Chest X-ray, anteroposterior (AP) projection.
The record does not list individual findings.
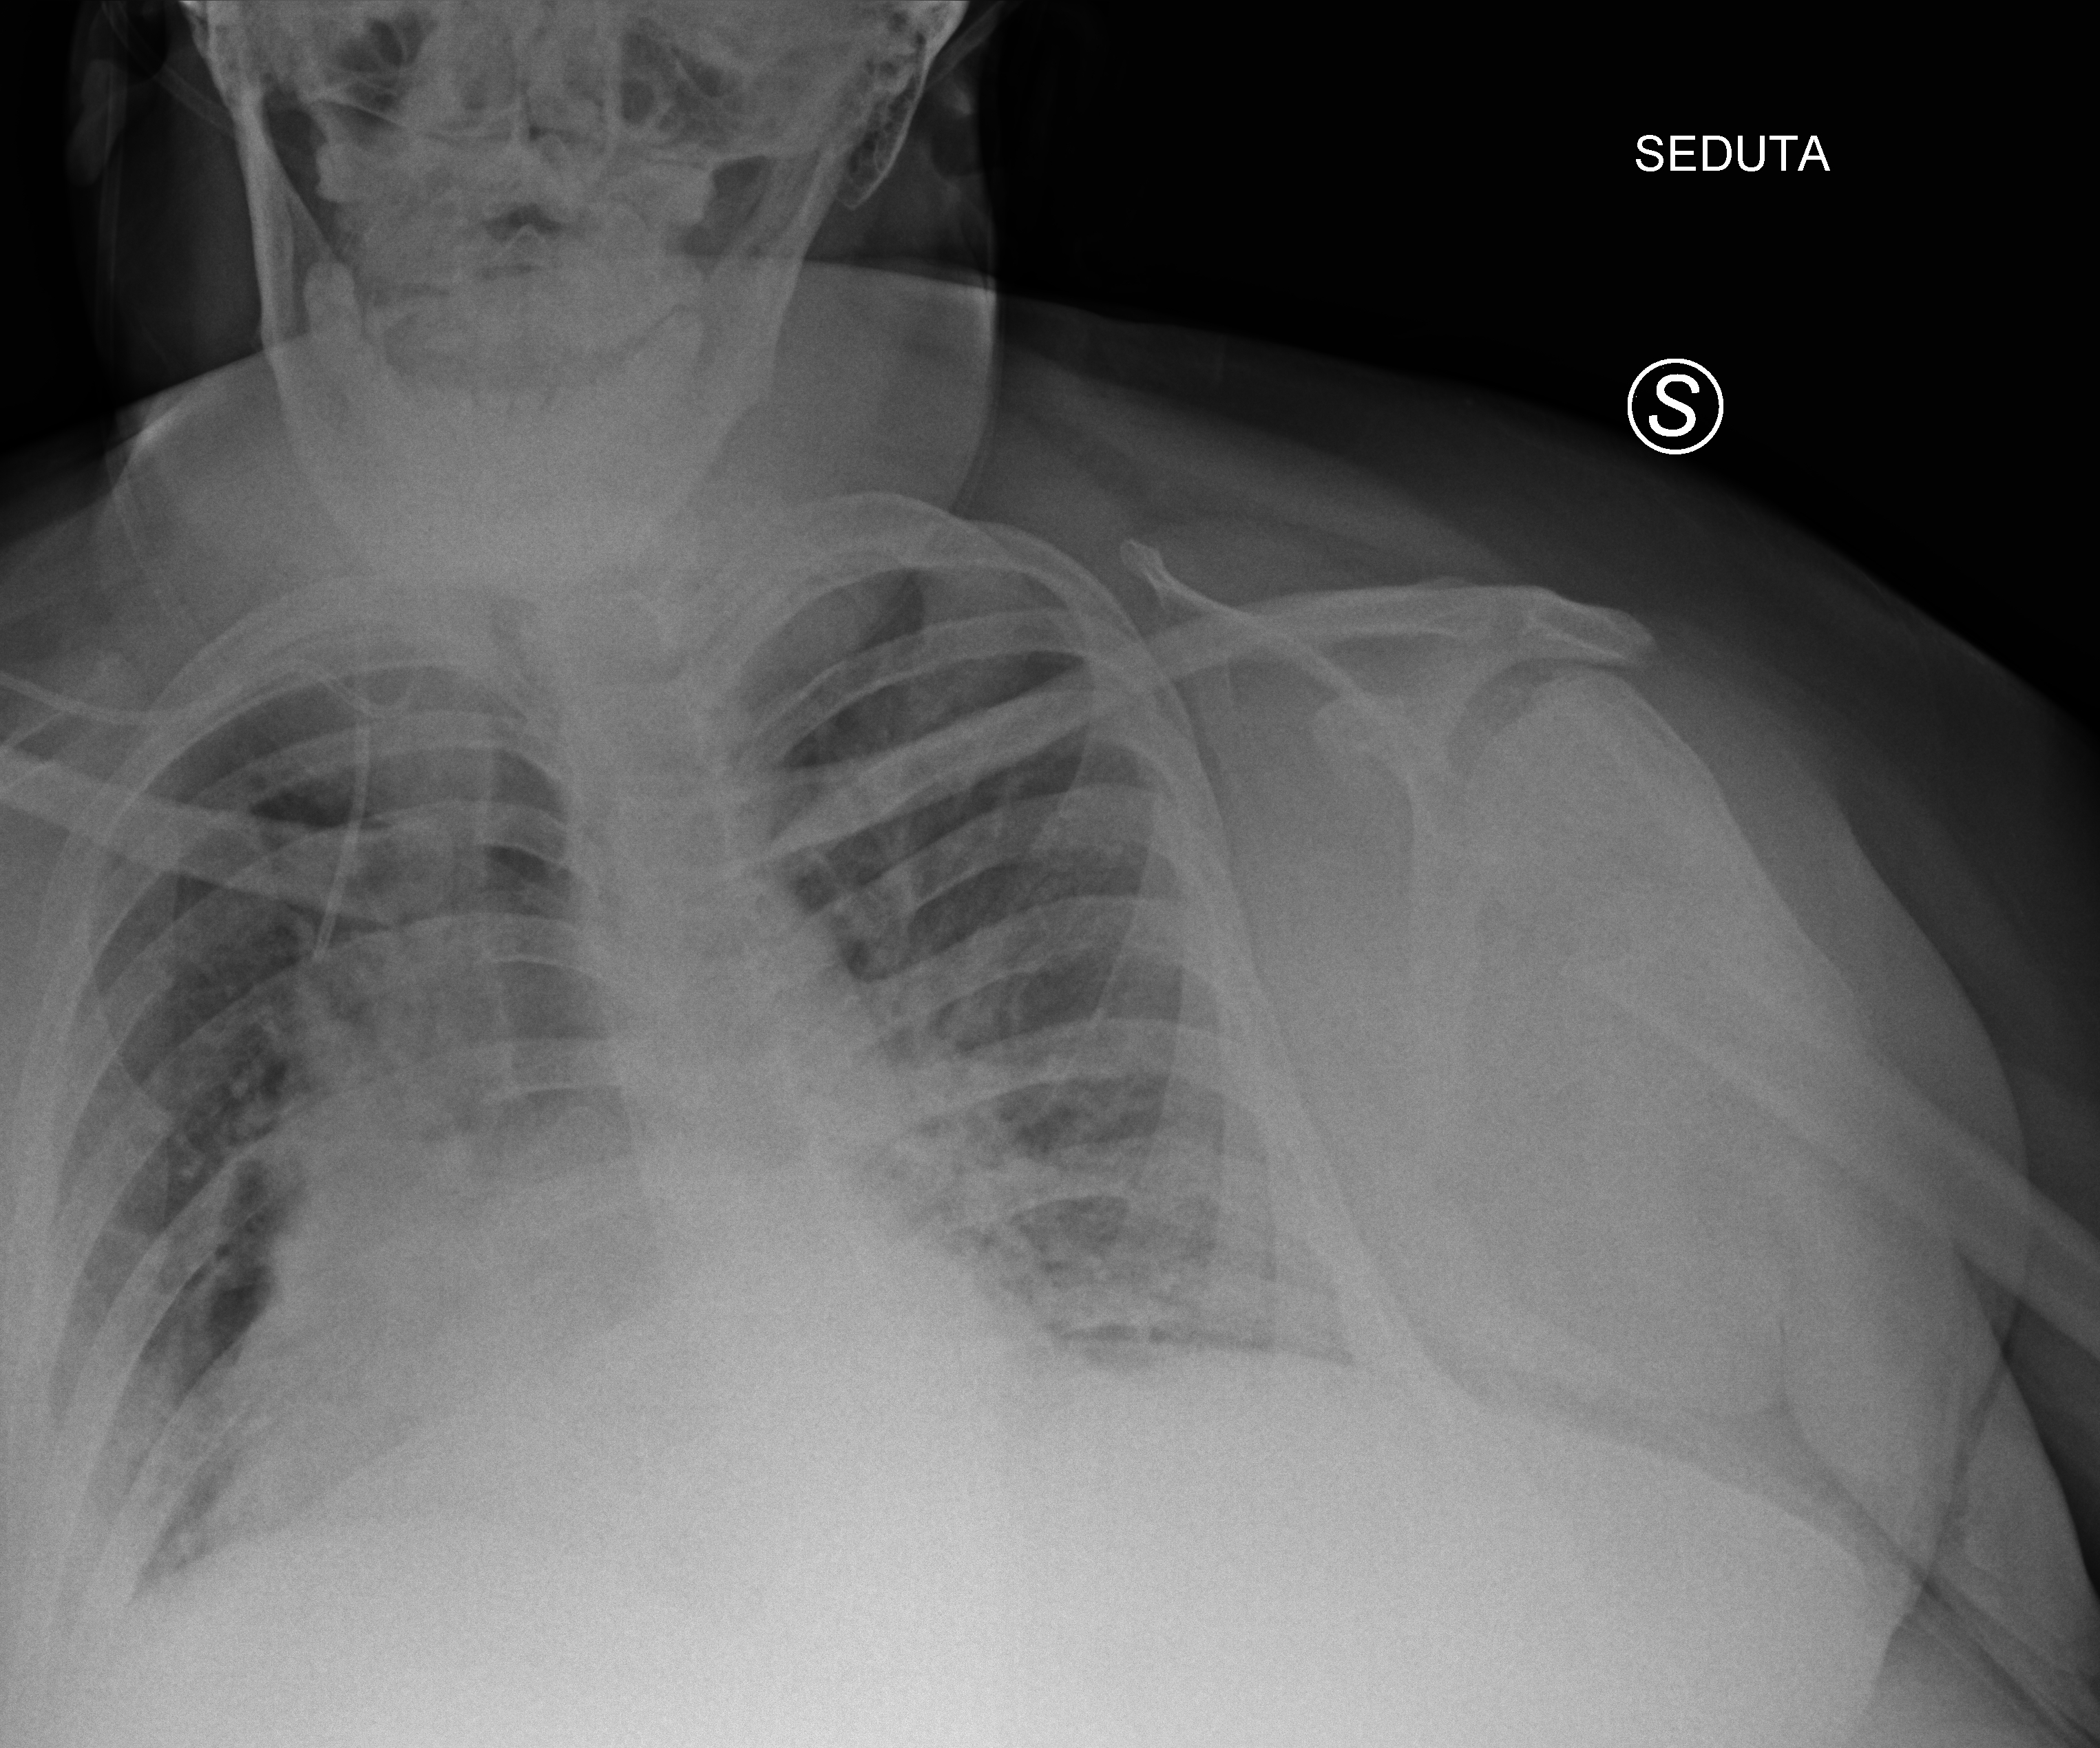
{"sars_cov_2_swab": "negative", "finding_label": "abnormal finding present"}